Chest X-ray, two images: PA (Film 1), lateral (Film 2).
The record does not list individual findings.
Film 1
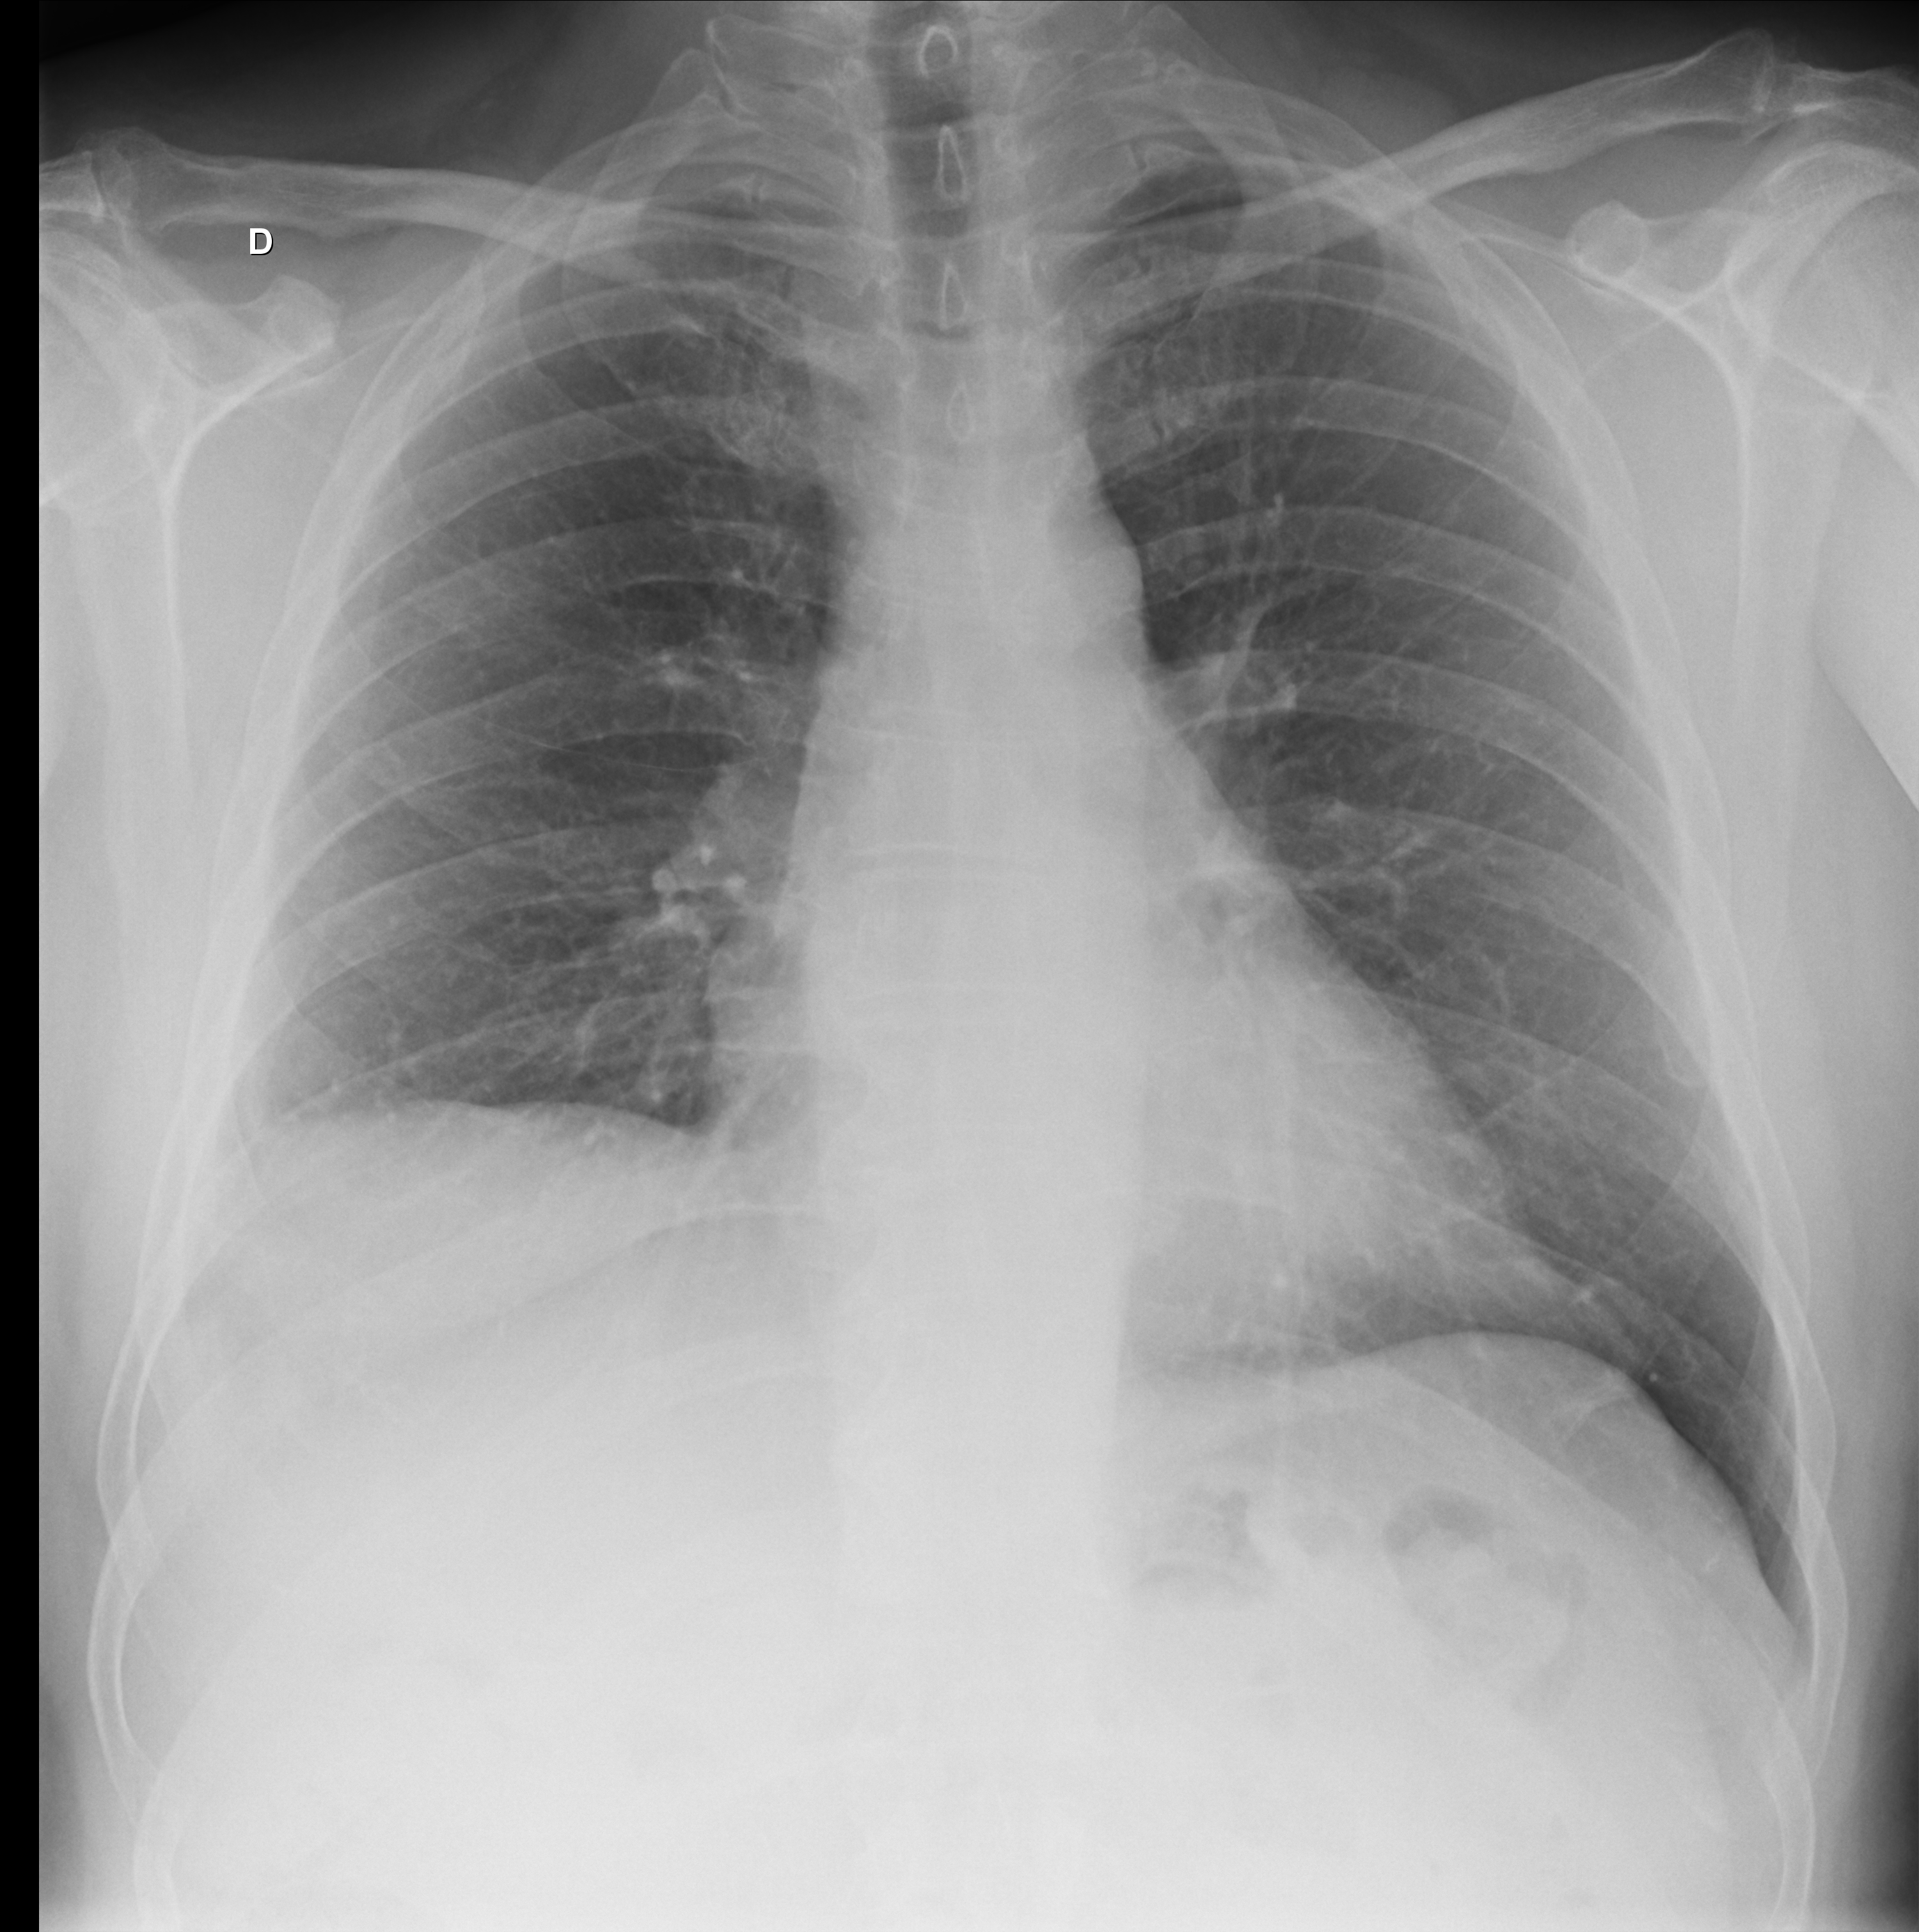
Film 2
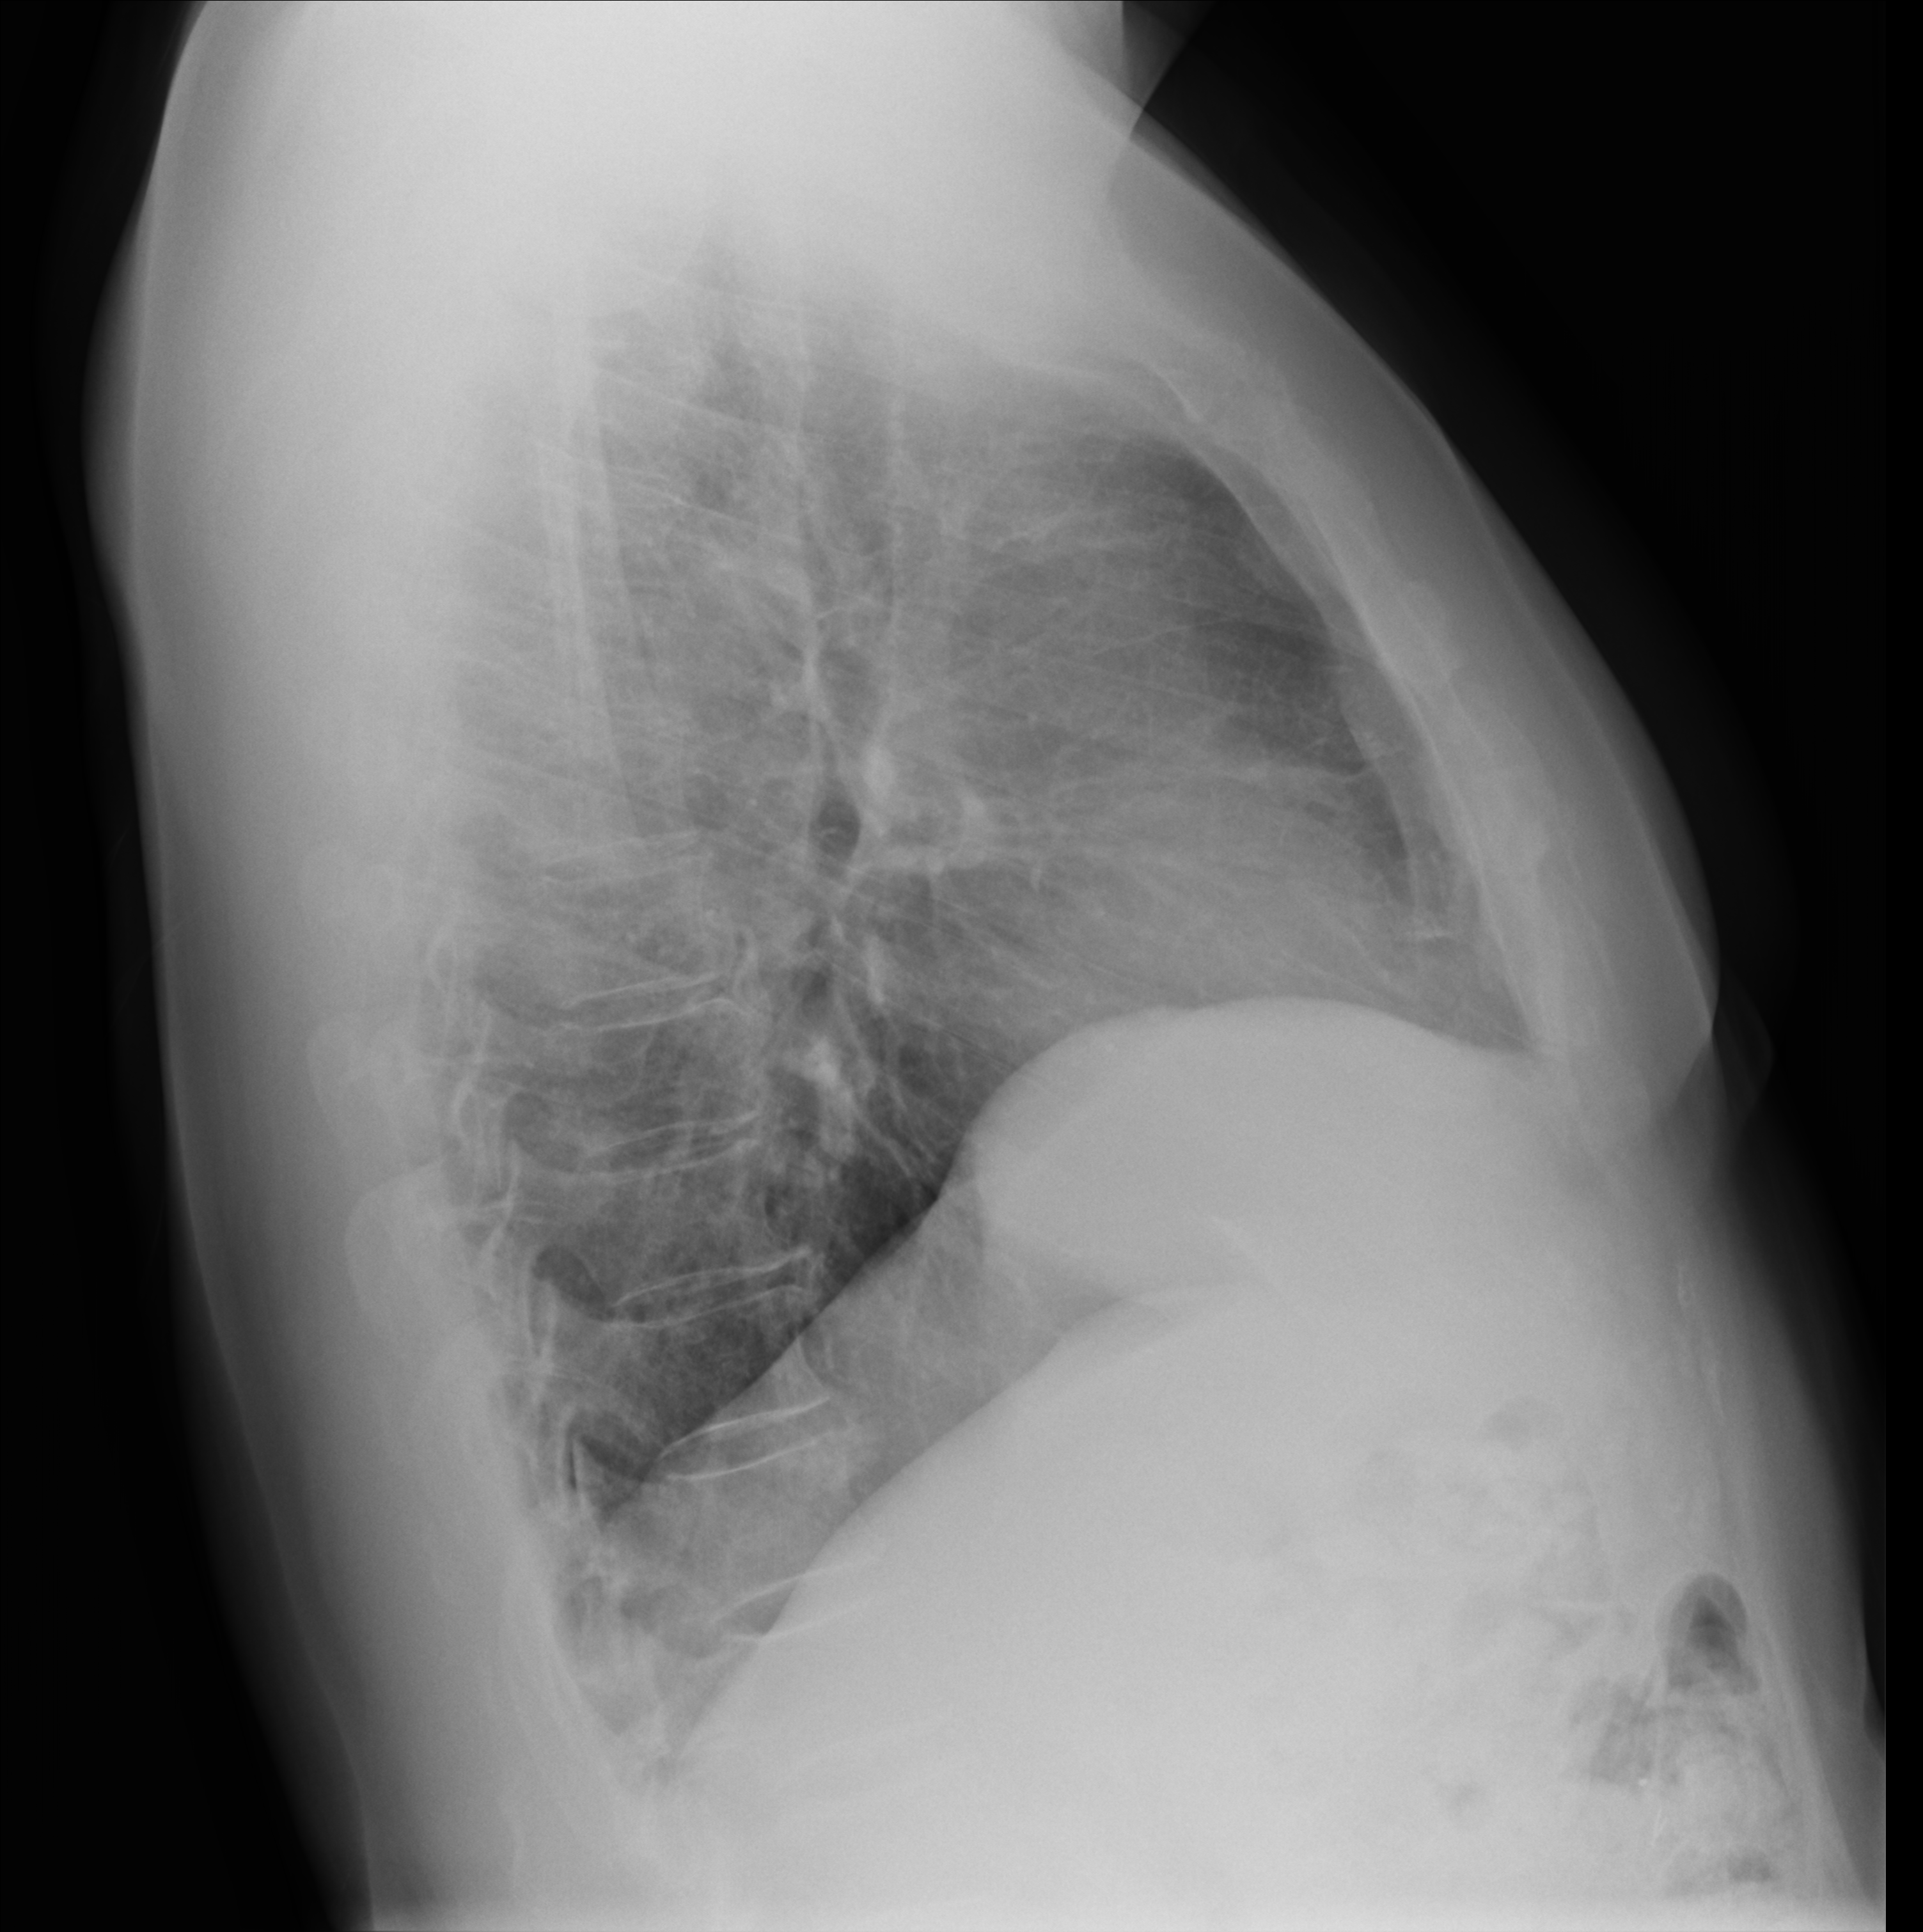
LABORATORY (SARS-CoV-2, nasopharyngeal swab):
Negative (virus not detected).
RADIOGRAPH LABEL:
No apparent lung abnormality.